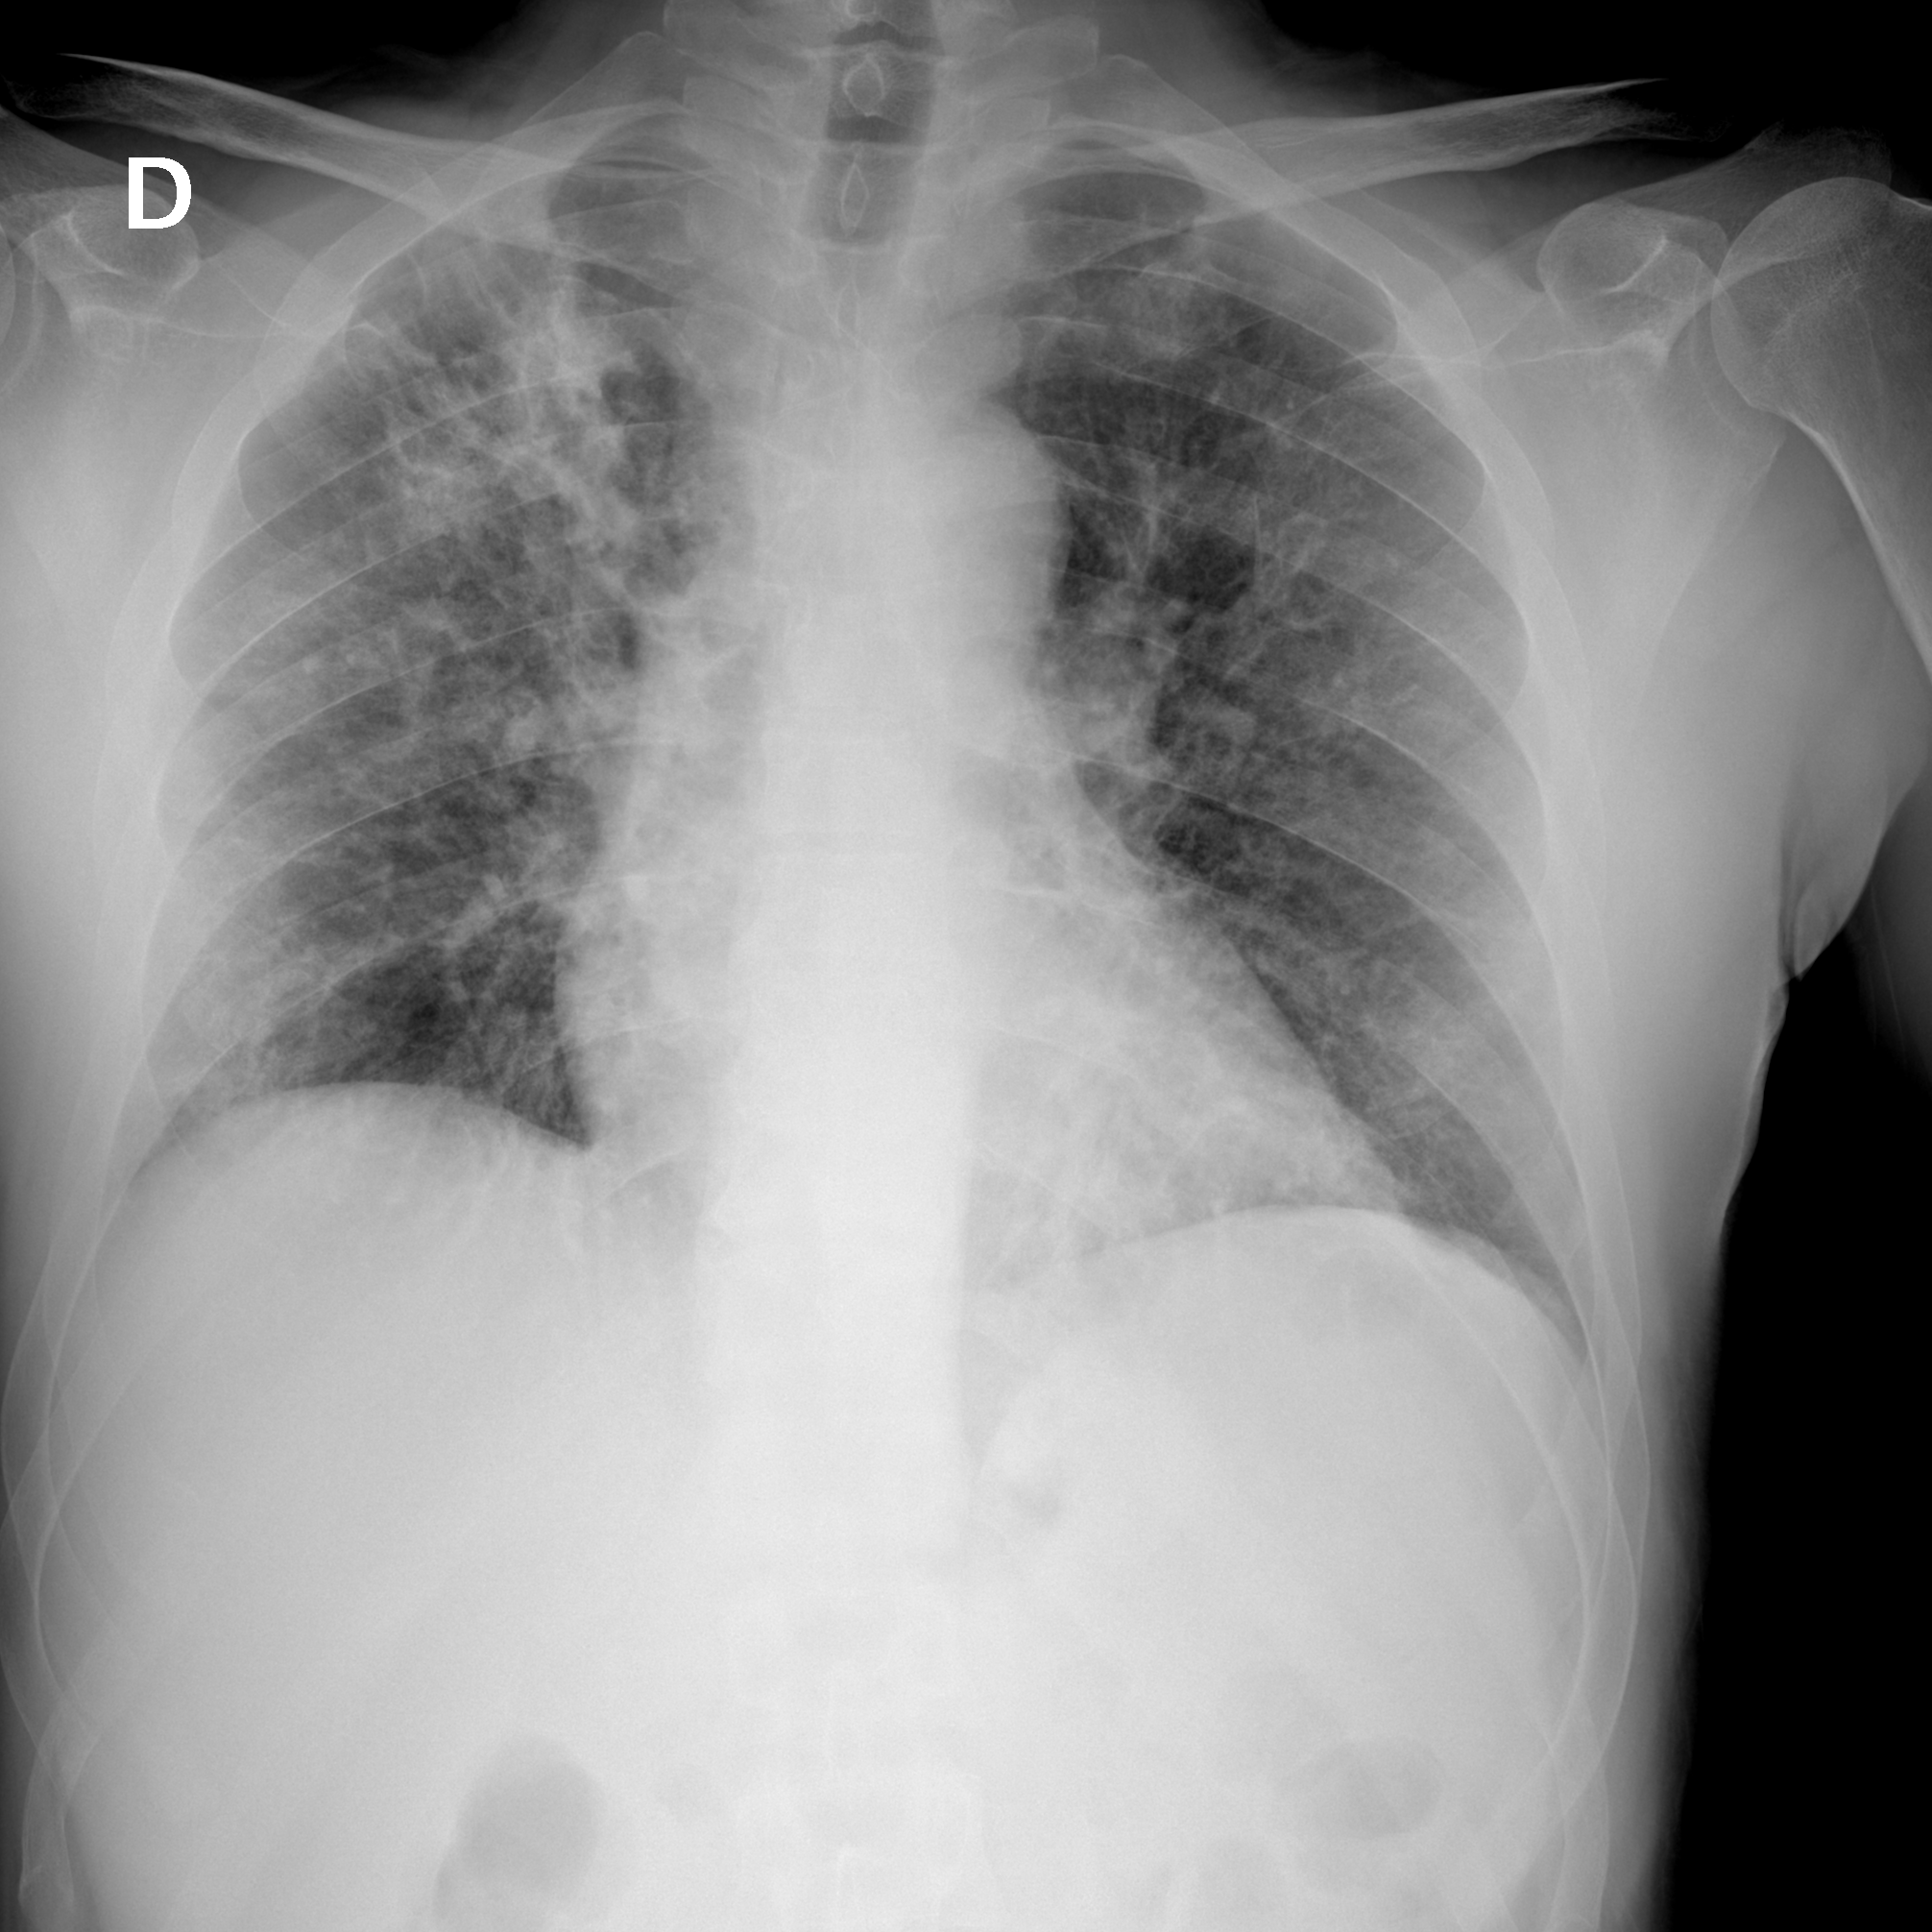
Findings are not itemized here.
Chest X-ray, AP (anteroposterior) projection.
The patient tested positive for COVID-19 on a nasopharyngeal swab.